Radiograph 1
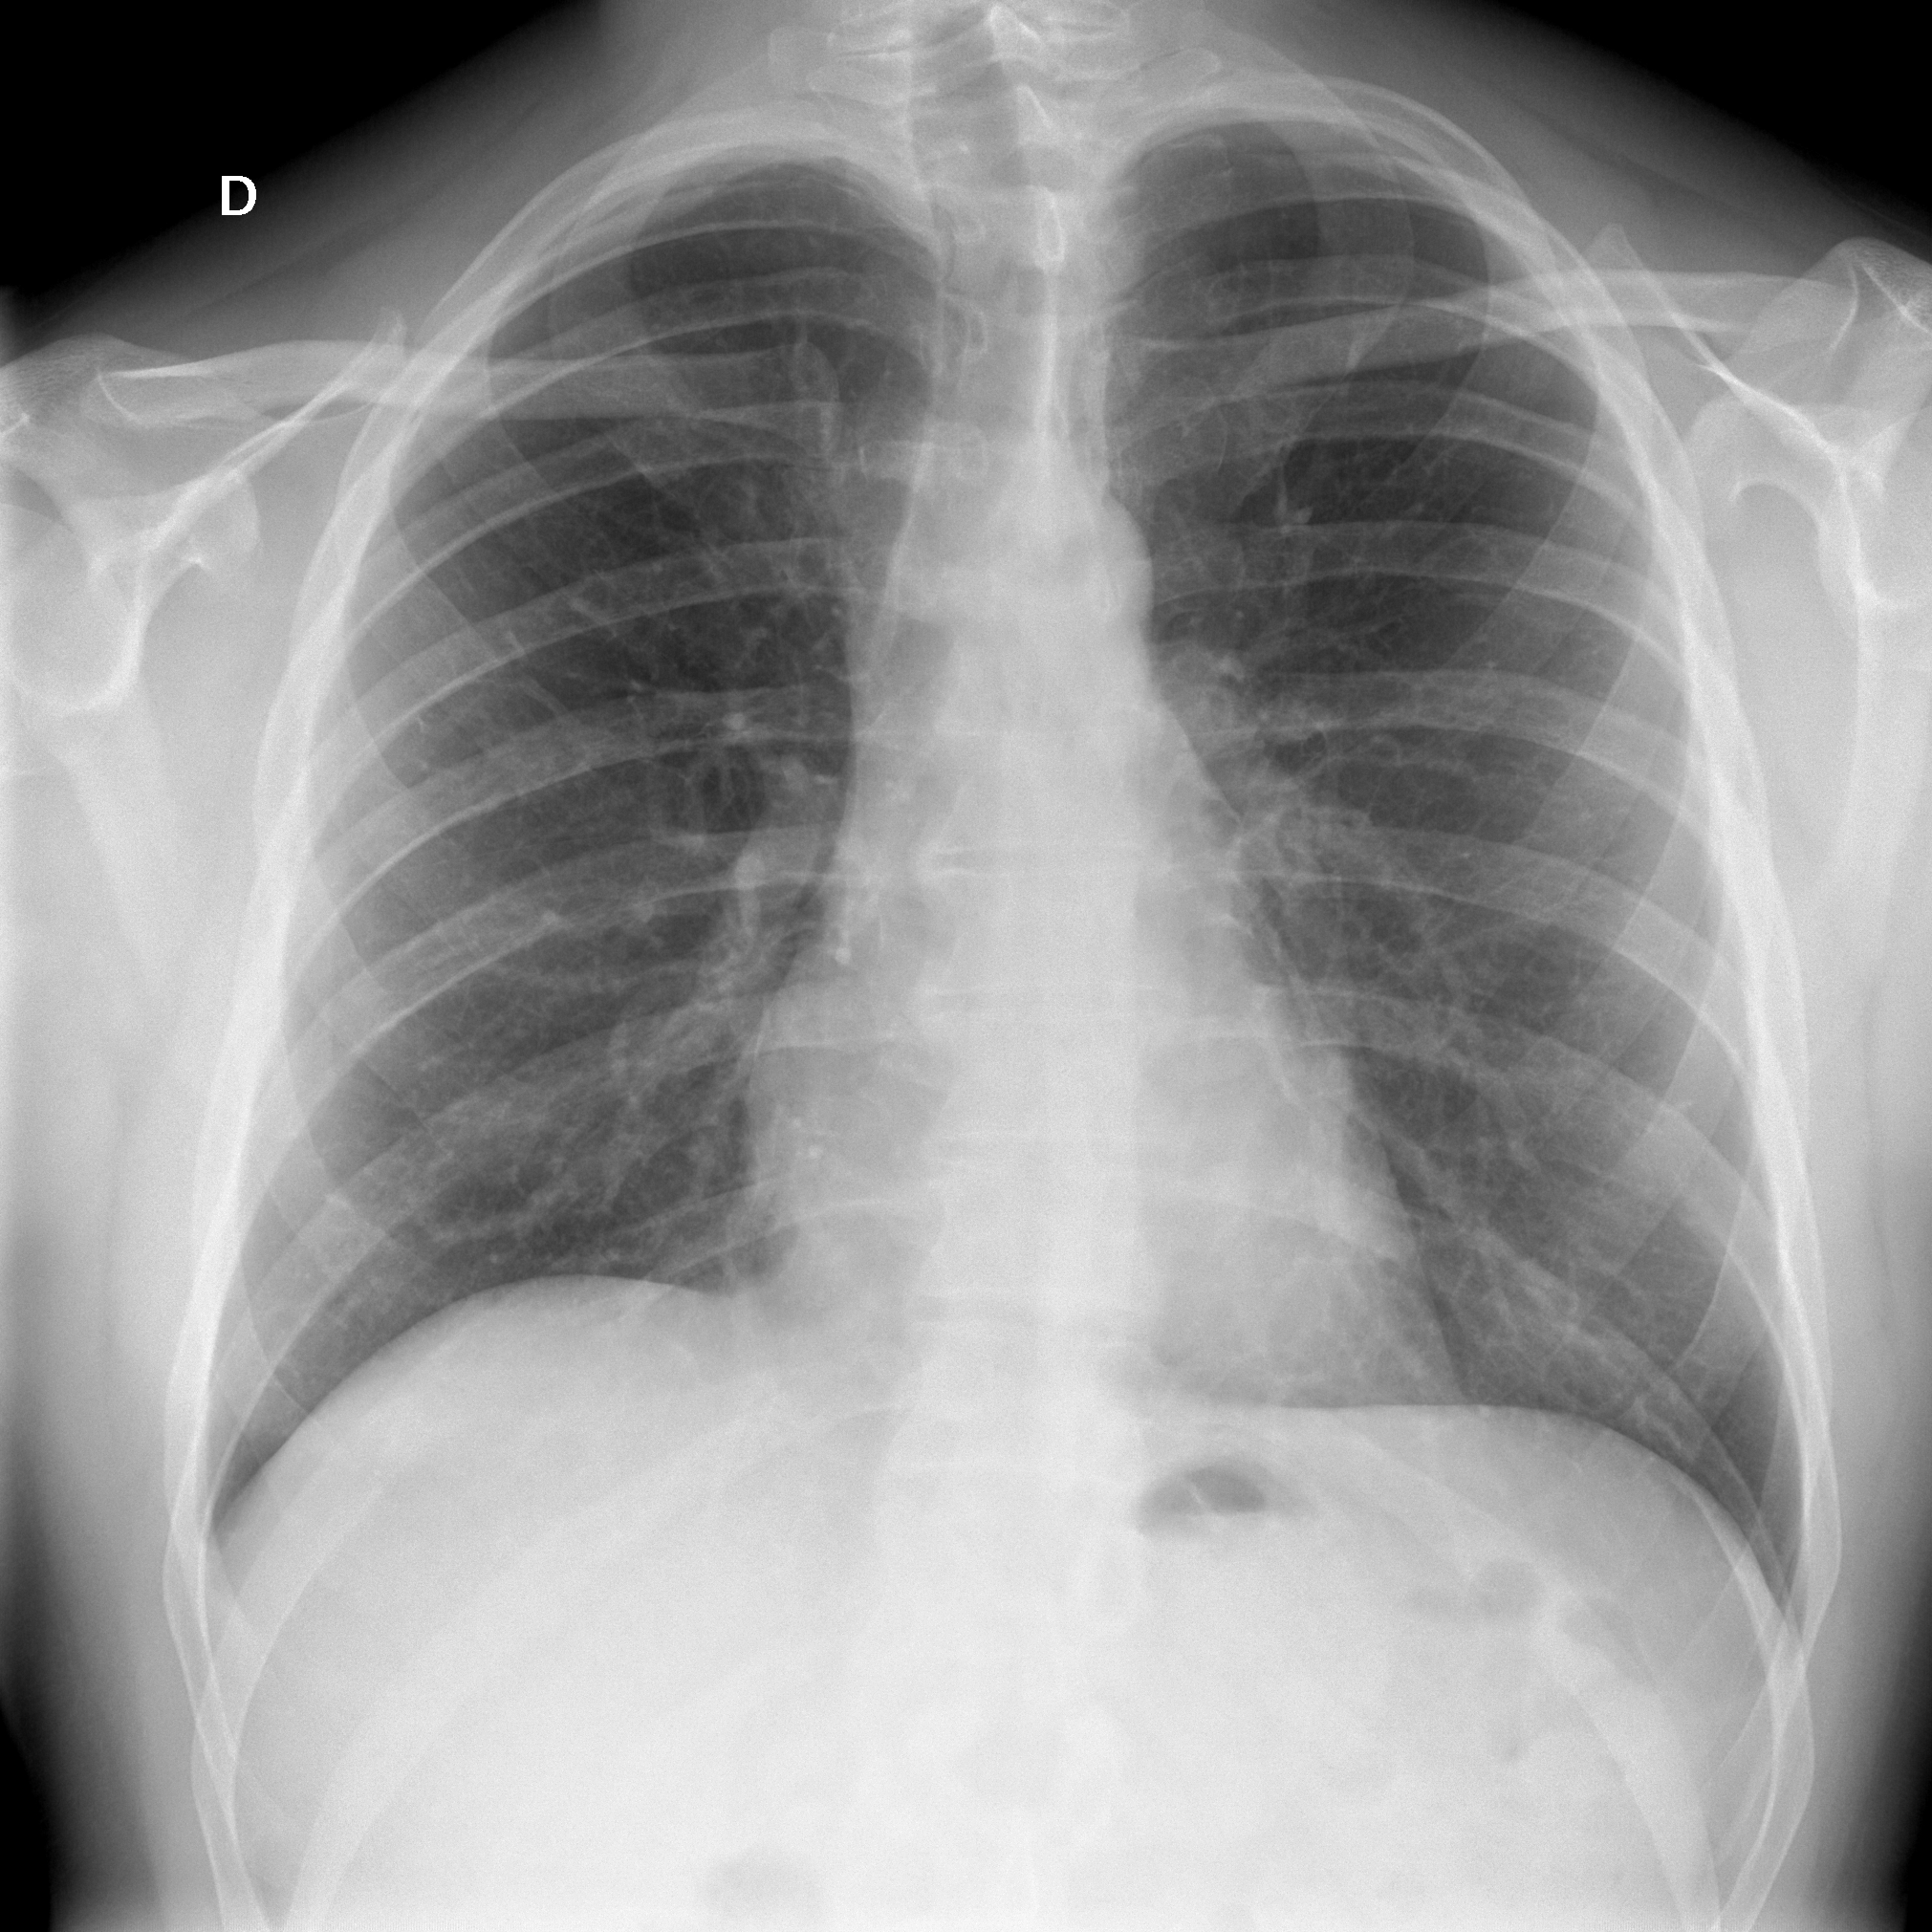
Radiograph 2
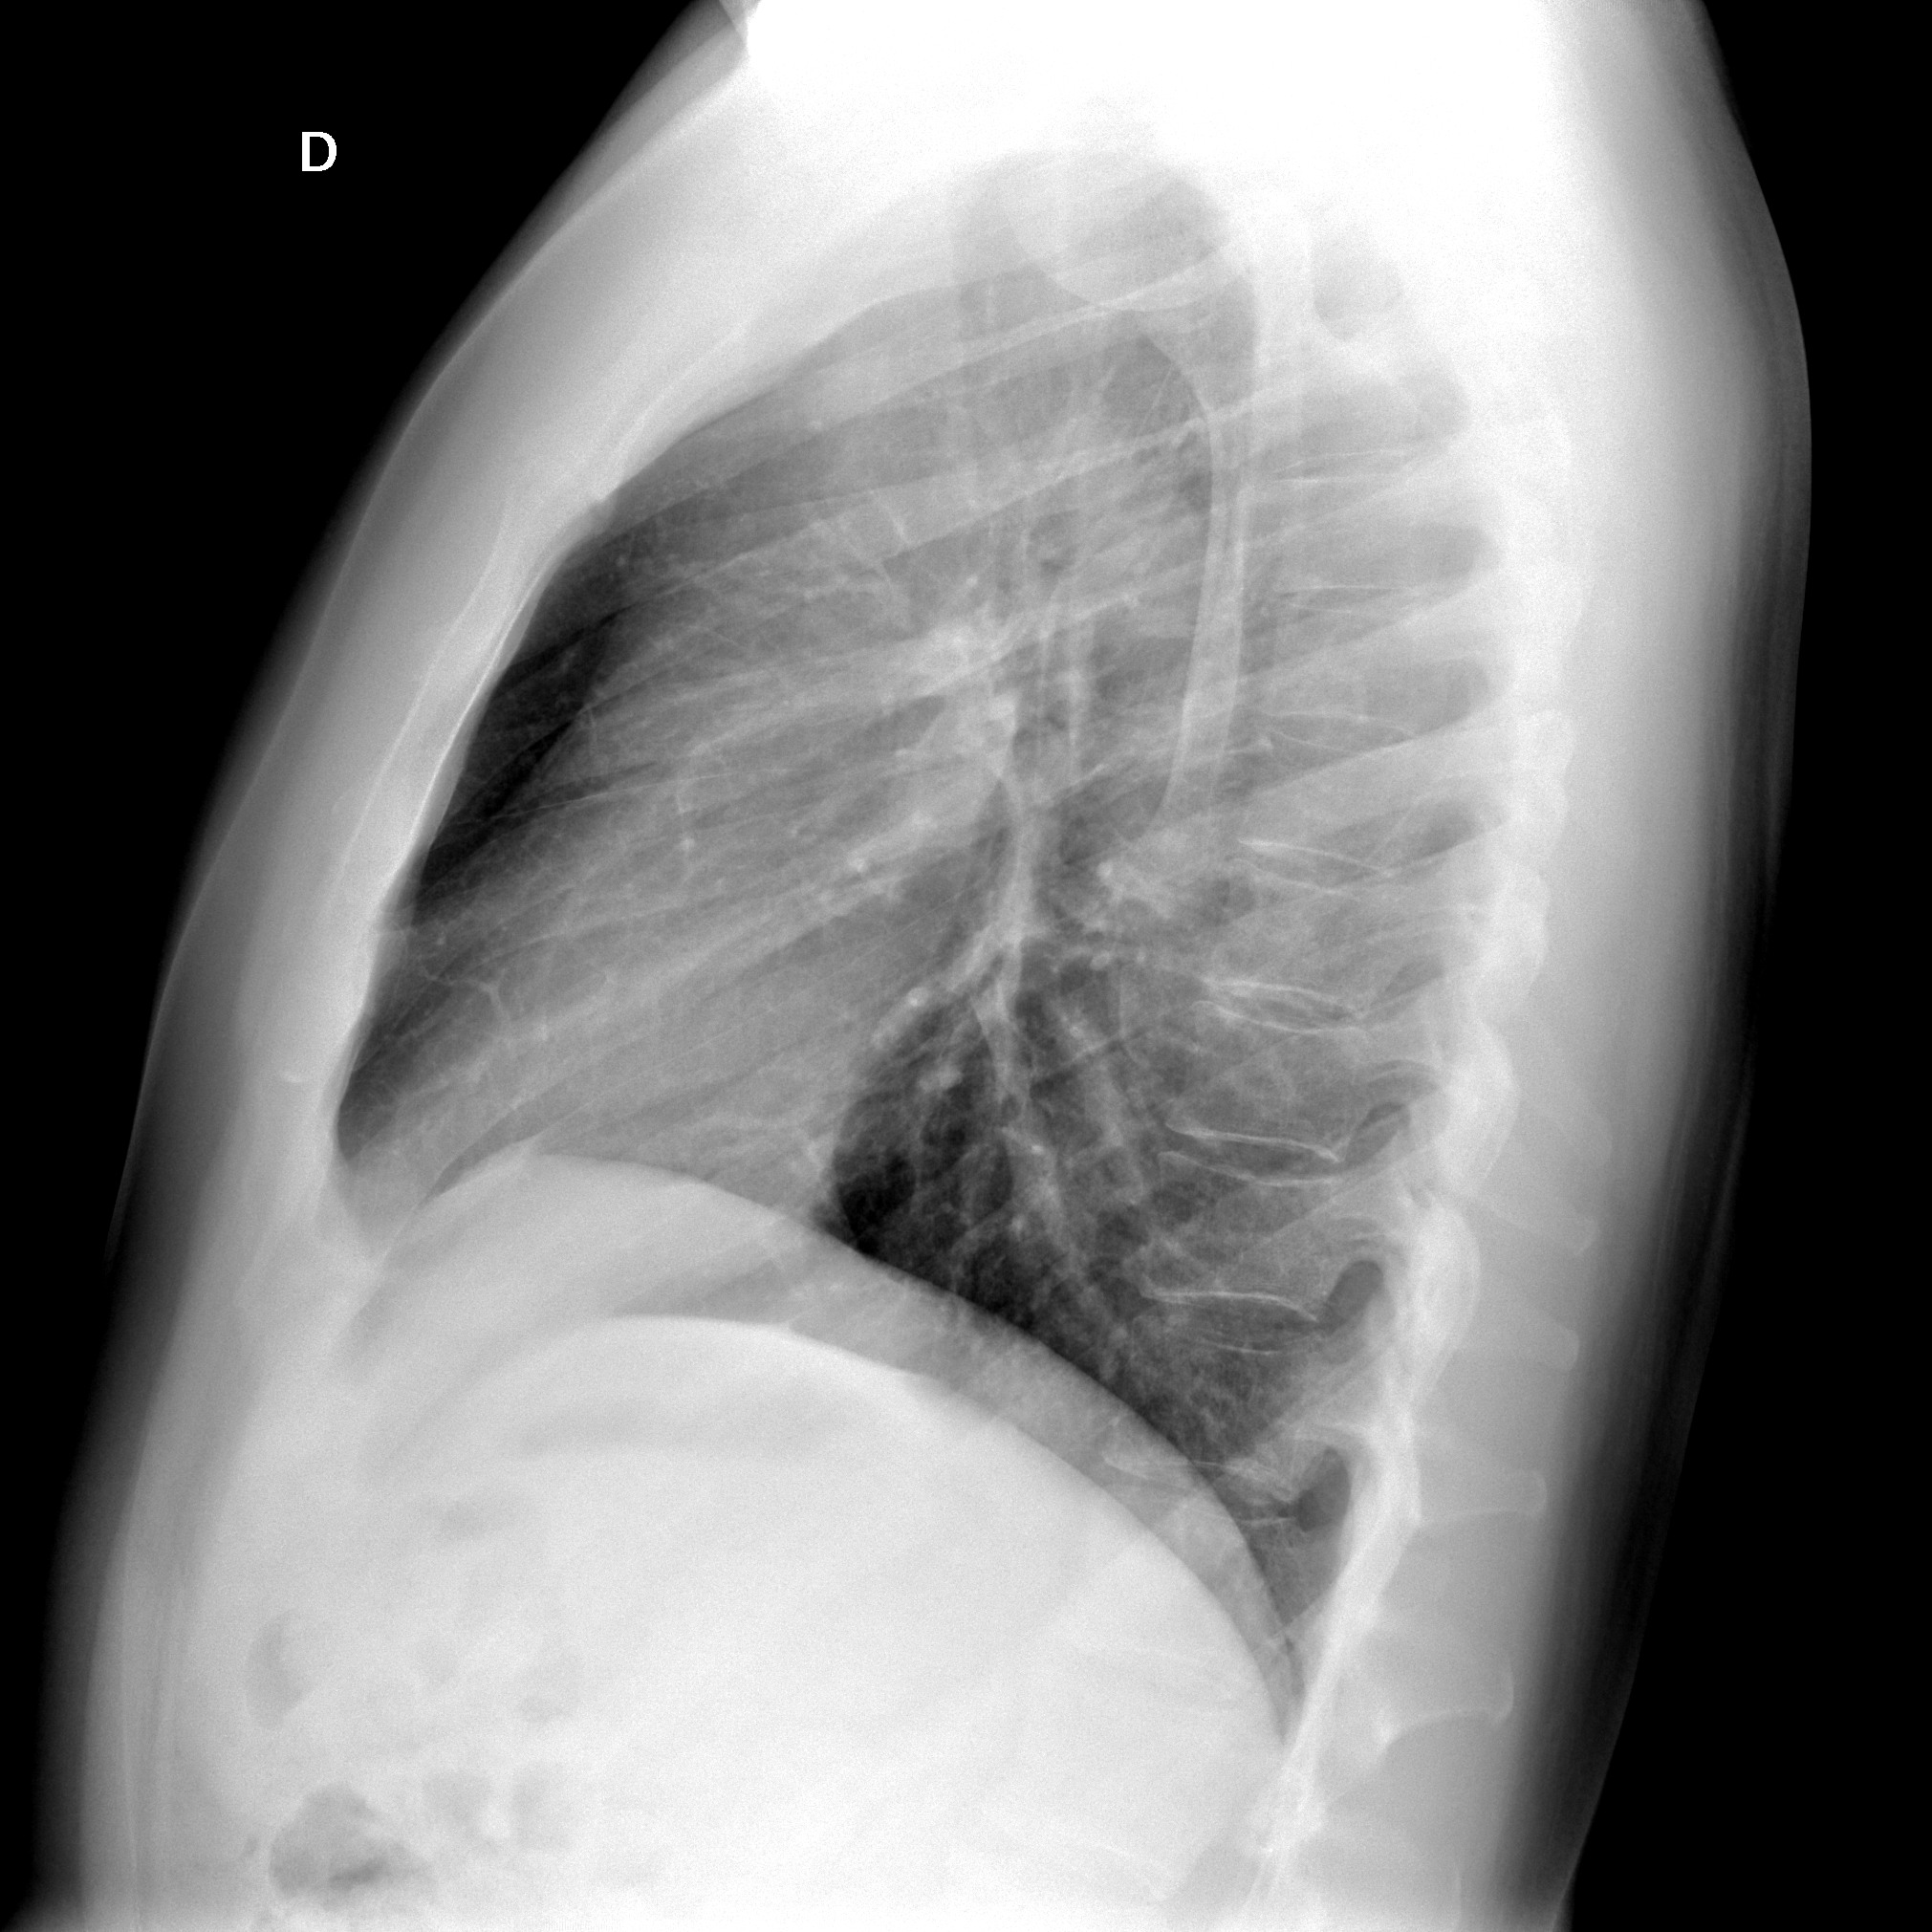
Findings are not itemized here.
Chest radiographs from one examination: PA (Radiograph 1), lateral (Radiograph 2).
The patient tested negative for COVID-19 on a nasopharyngeal swab.
The examination was classed as showing no apparent lung pathology.